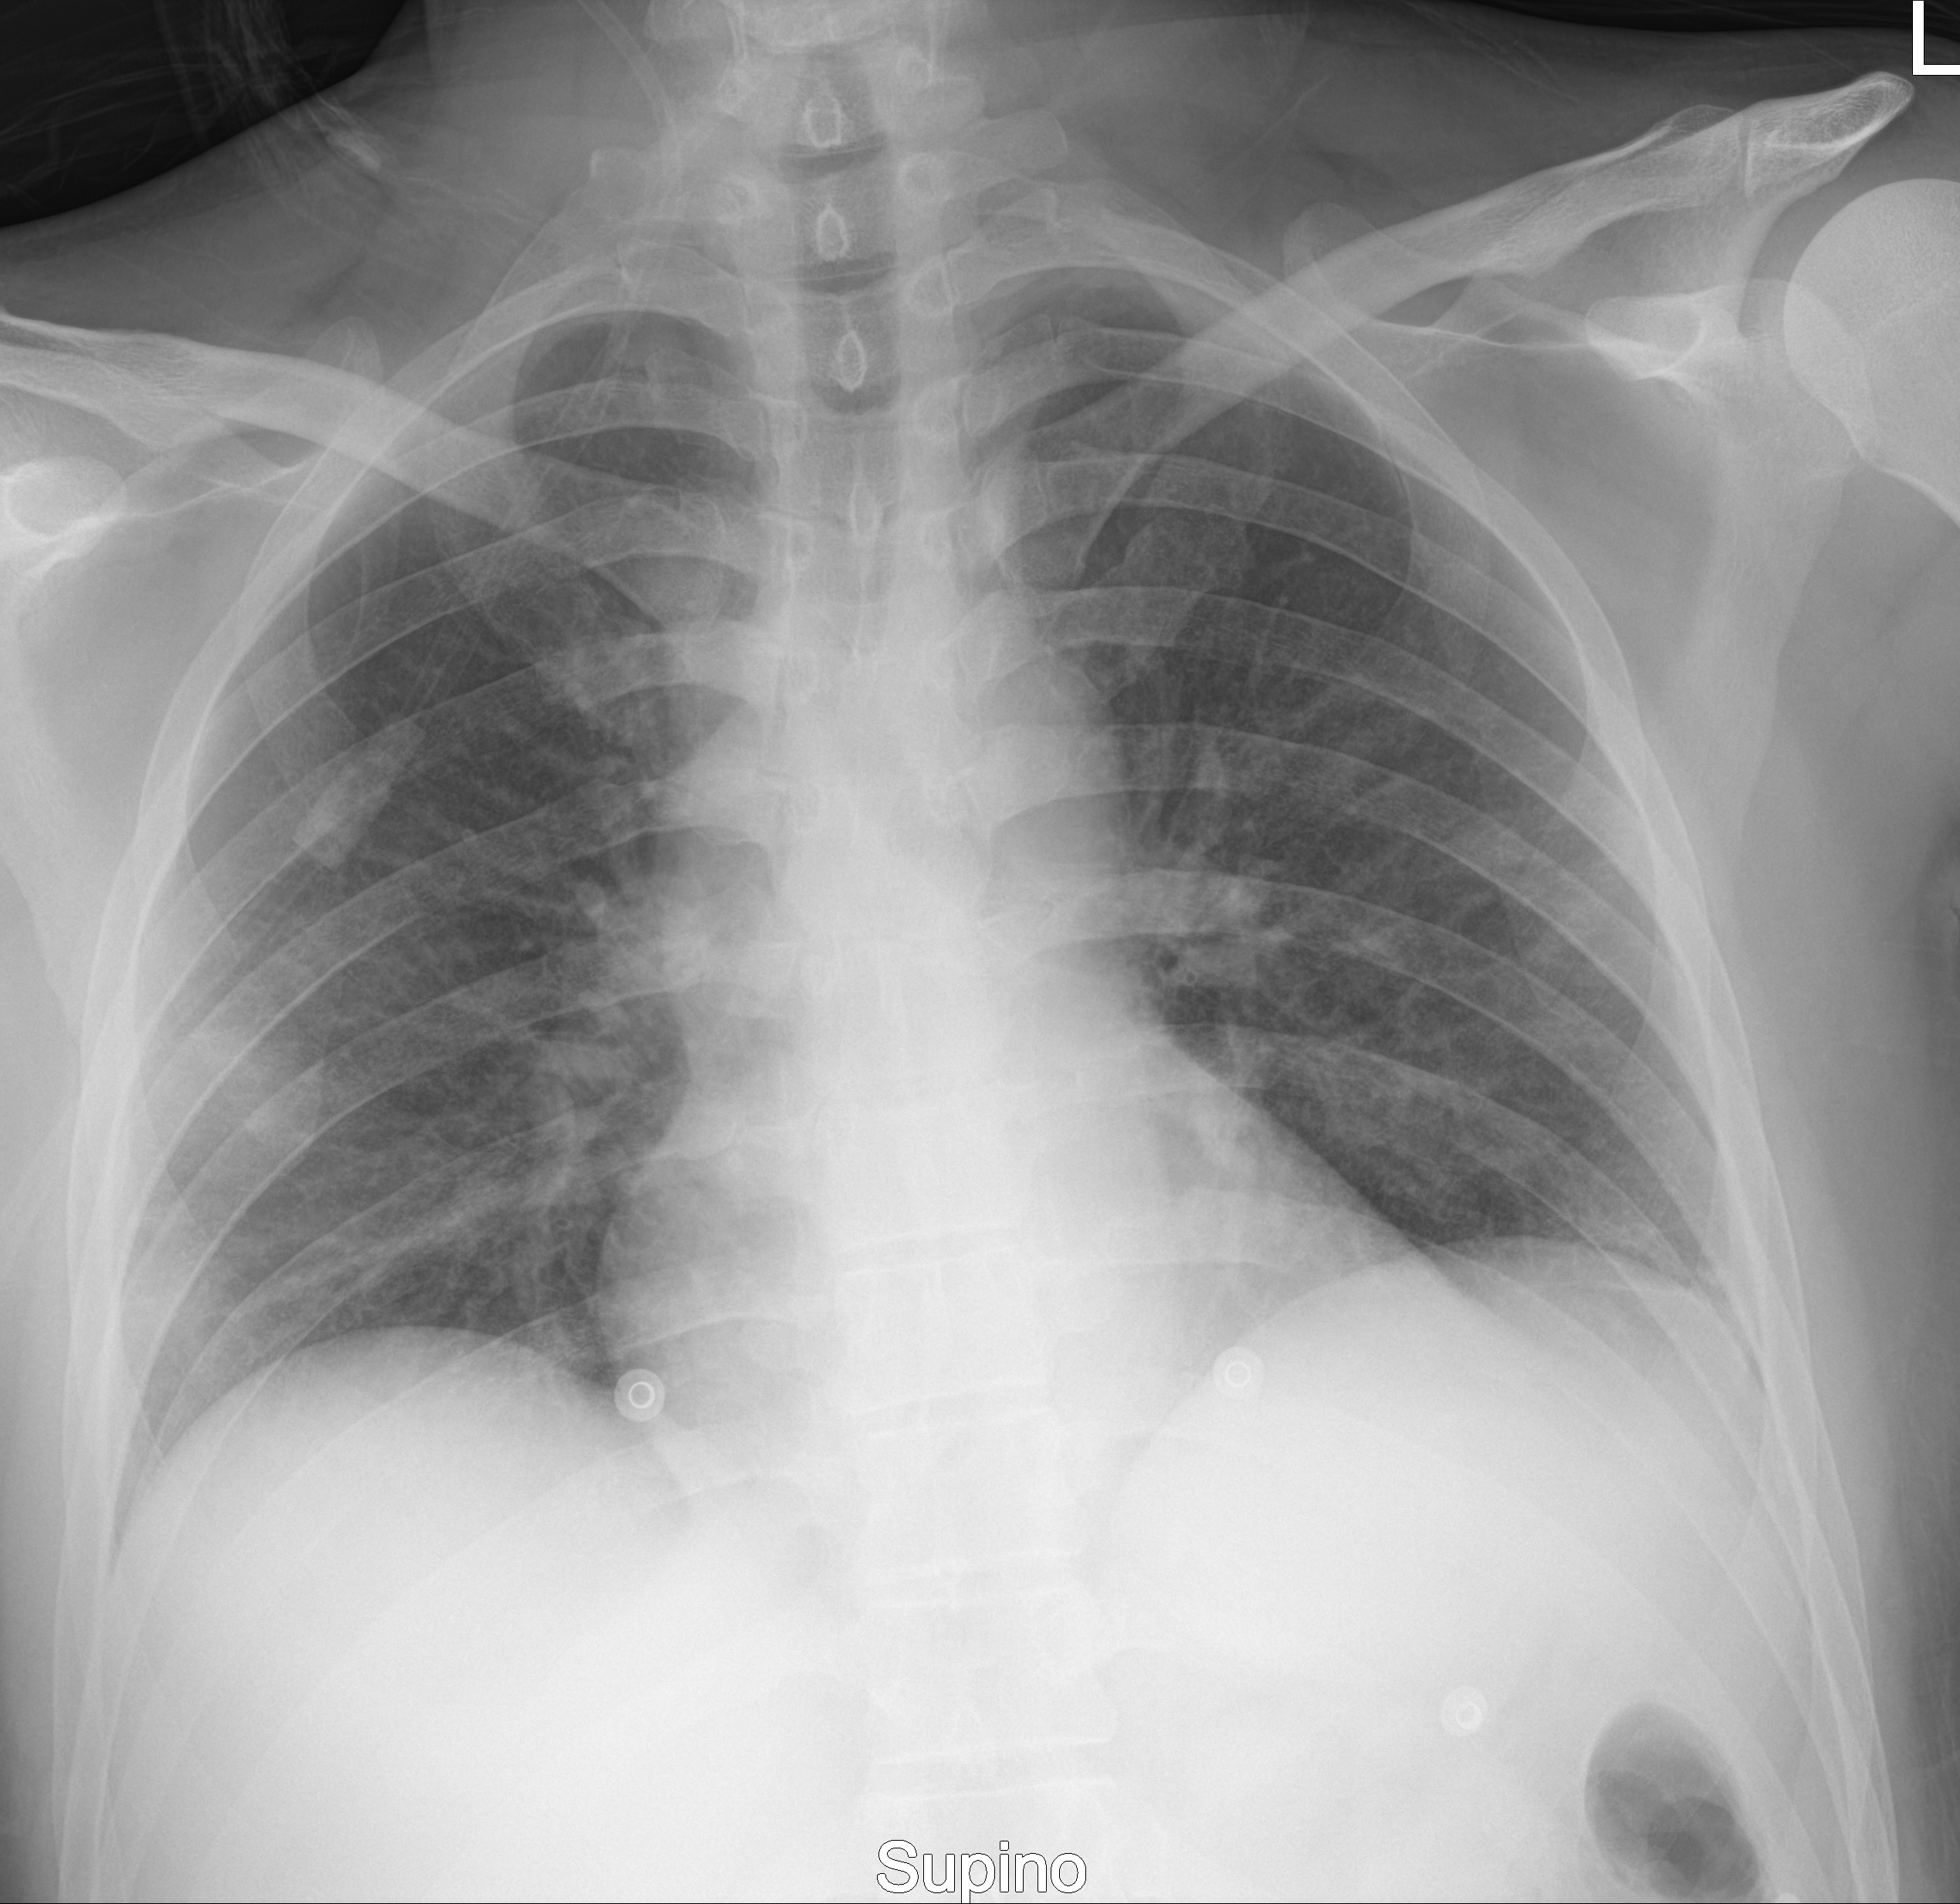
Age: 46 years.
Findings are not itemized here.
Study: CXR
View: anteroposterior (AP)
Patient sex: male
SARS-CoV-2 swab result: positive (virus detected)